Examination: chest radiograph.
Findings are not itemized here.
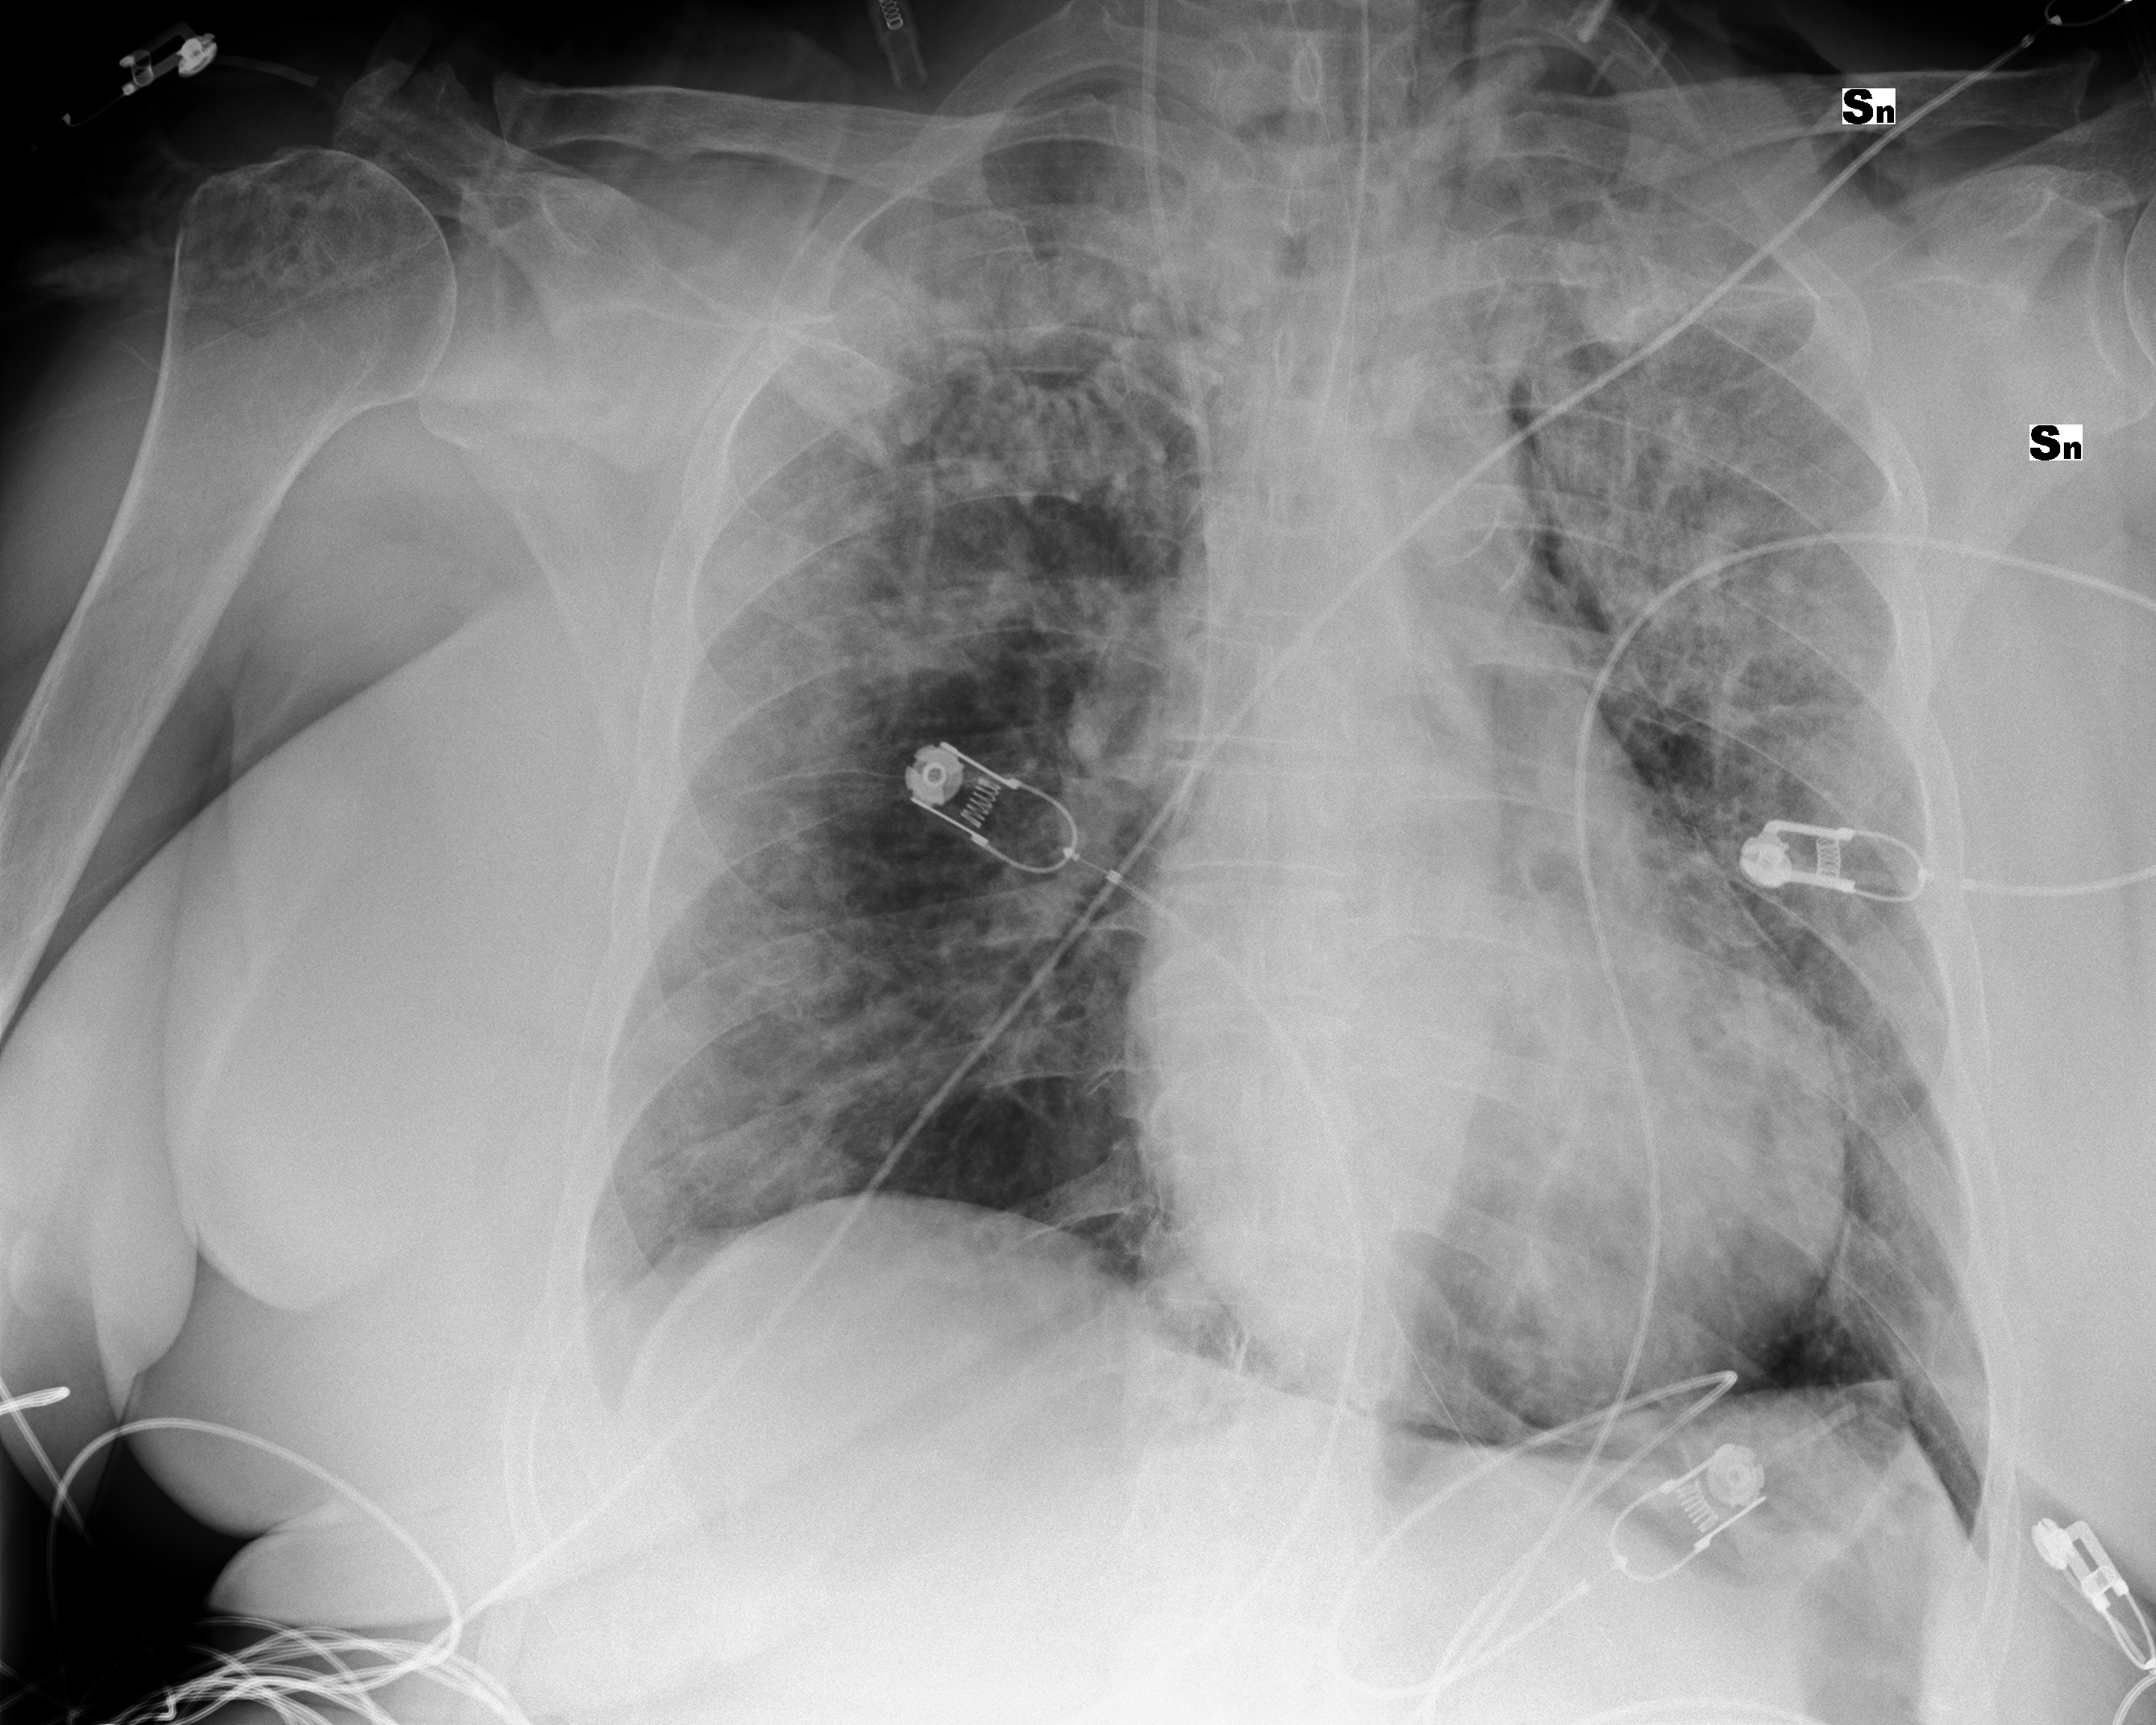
The patient's COVID-19 swab test came back positive.